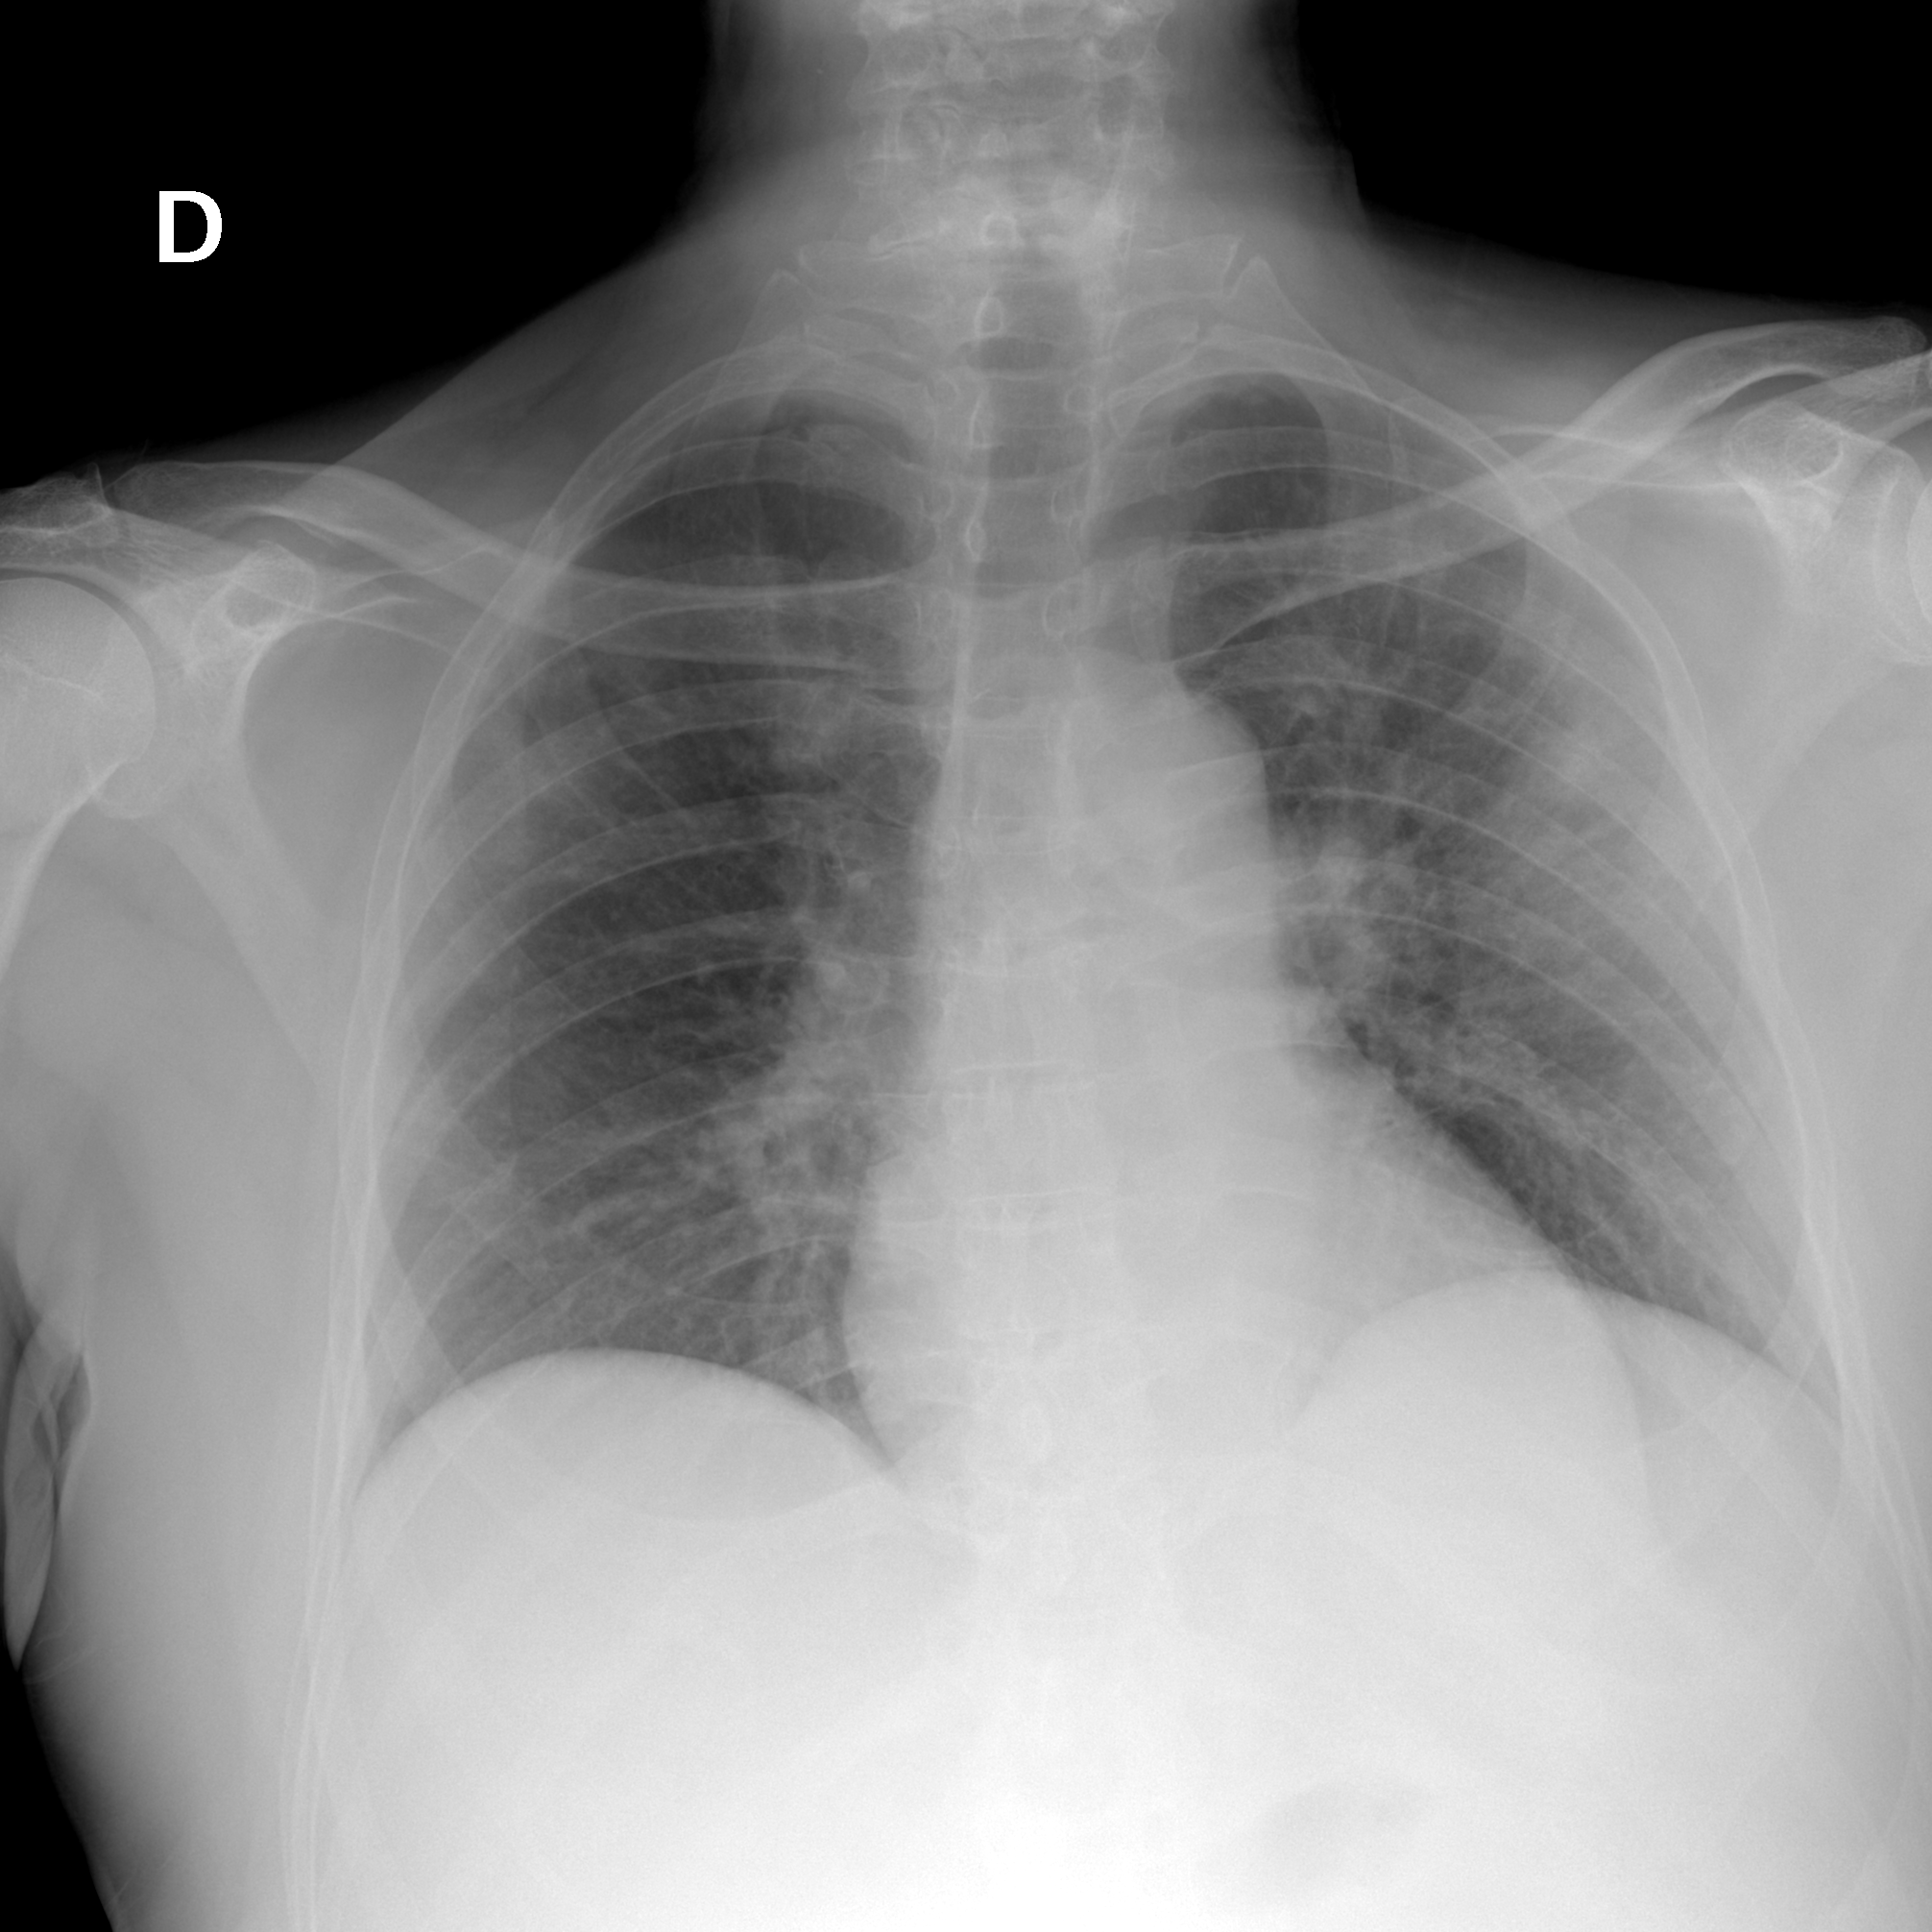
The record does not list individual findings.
Examination: chest radiograph, single AP view.
Laboratory testing of a nasopharyngeal swab was positive for SARS-CoV-2.